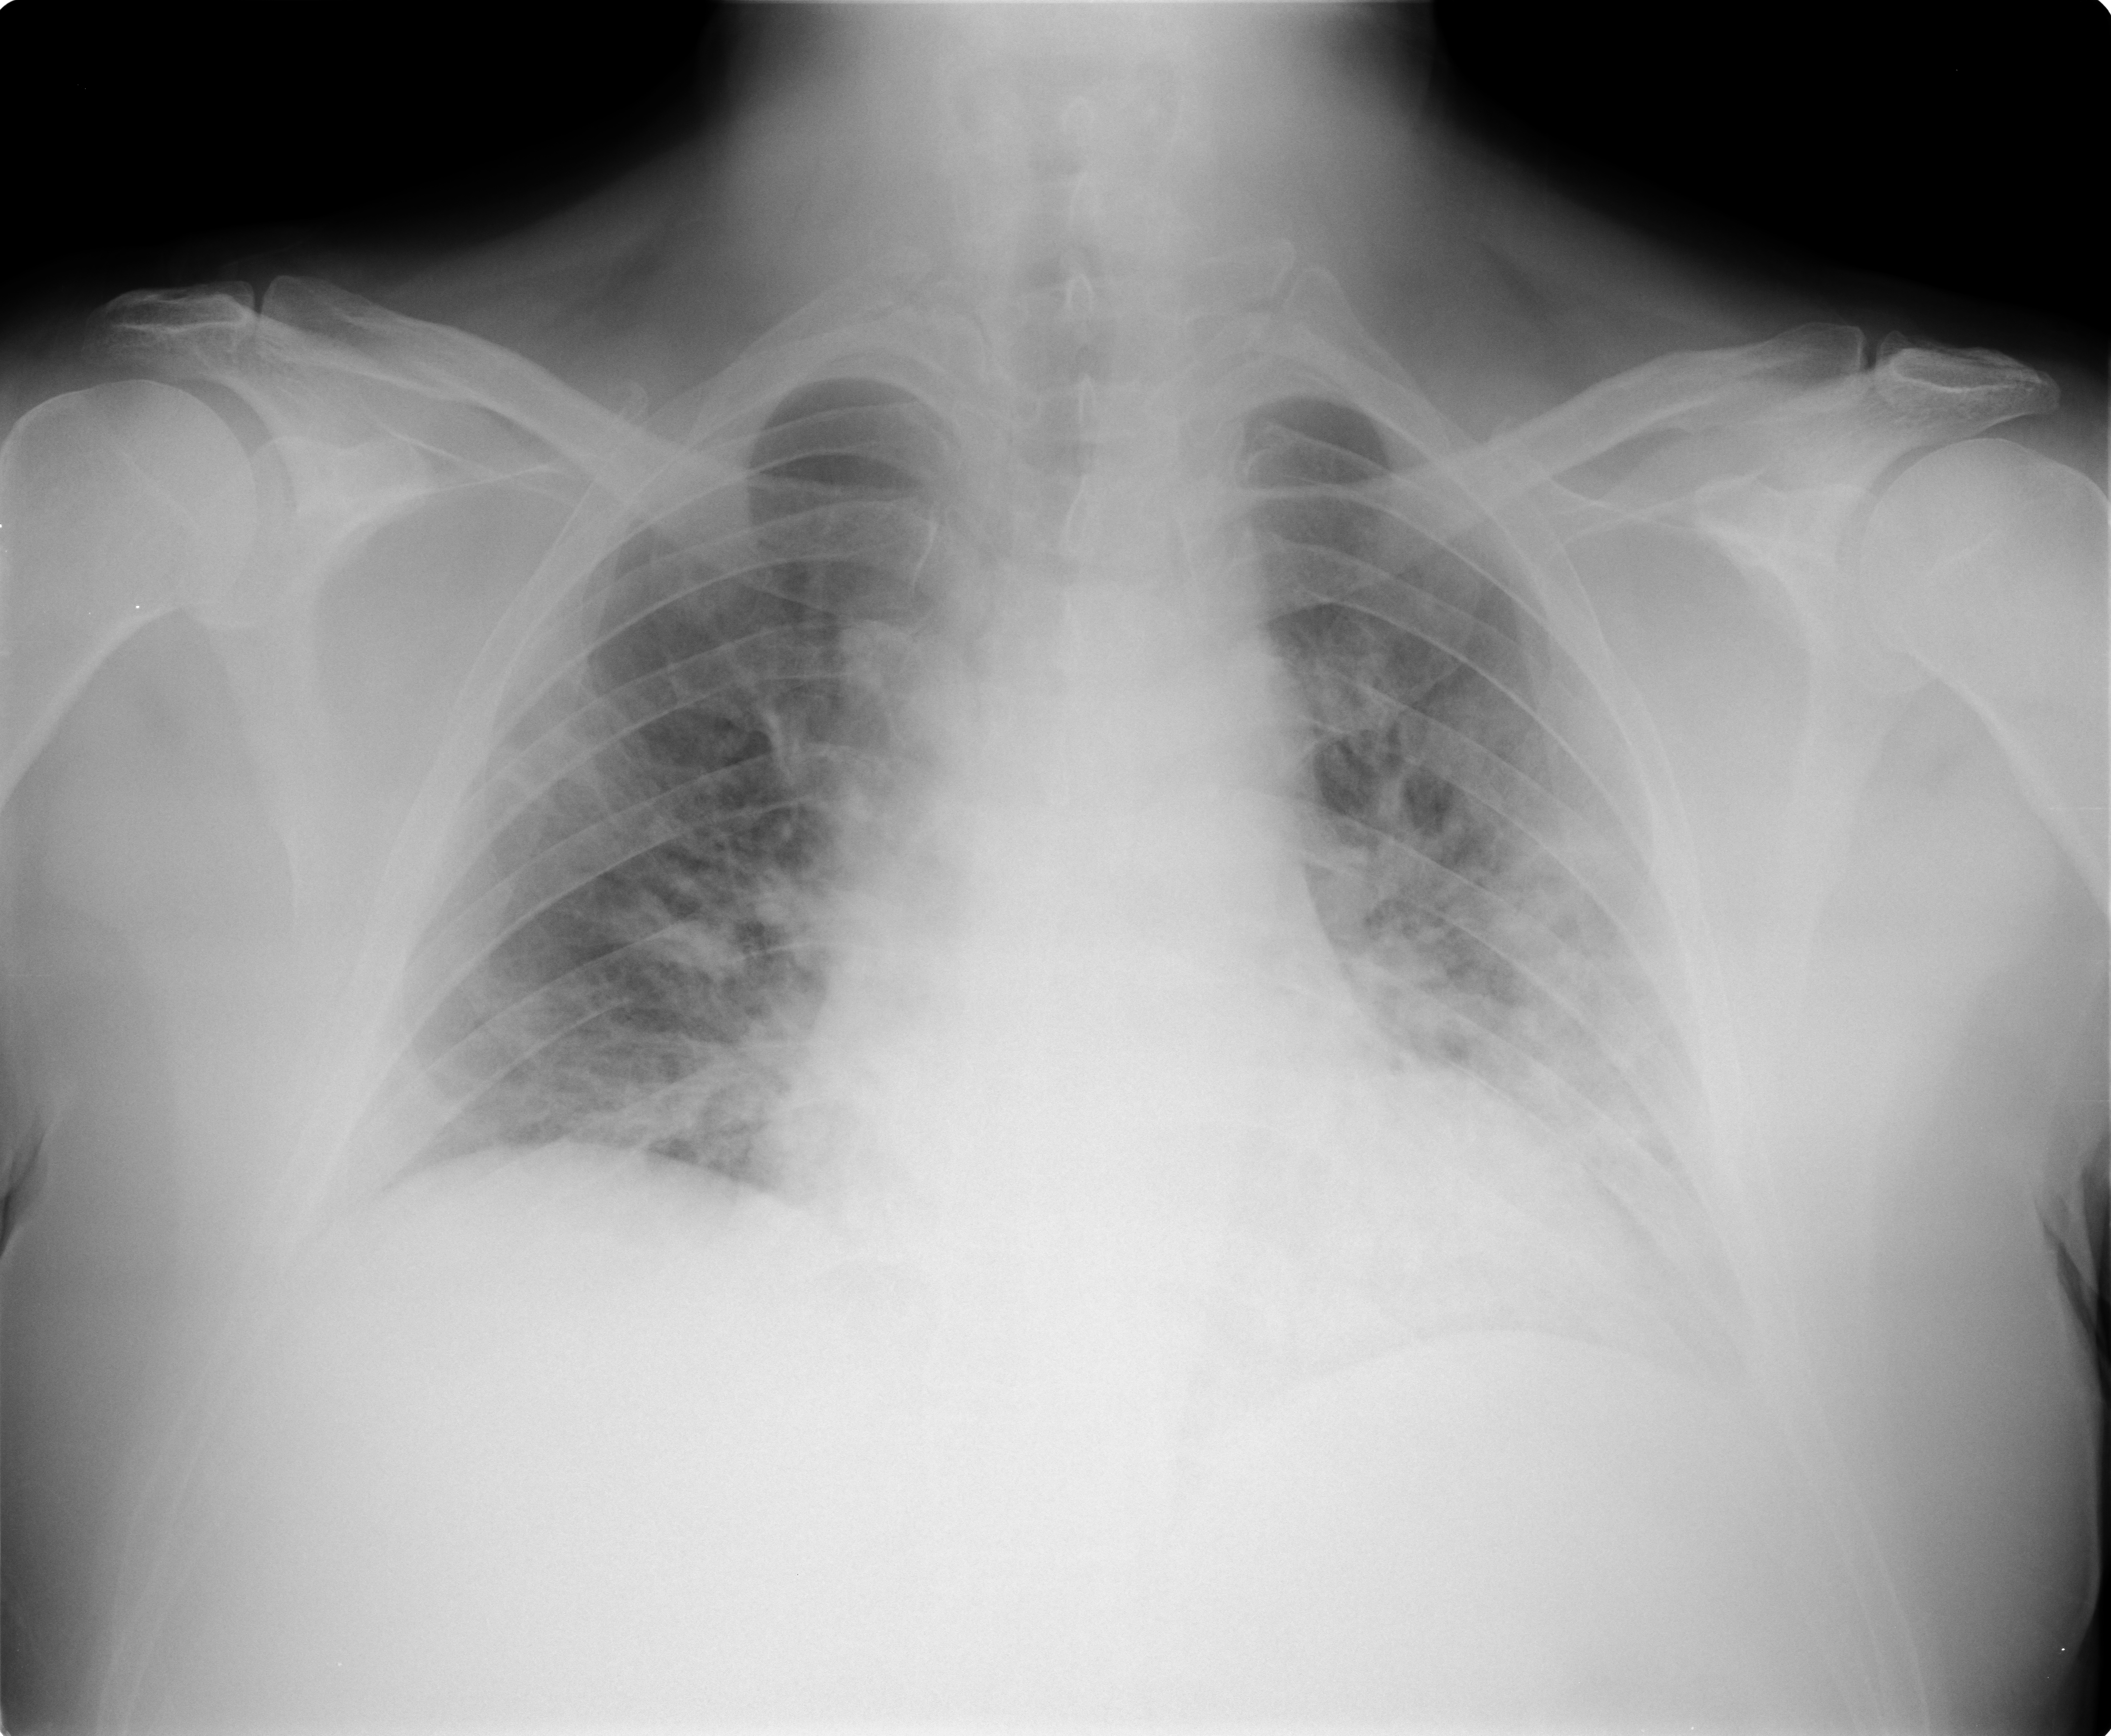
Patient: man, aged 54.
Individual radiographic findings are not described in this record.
This is a radiograph of the chest.
LABORATORY (SARS-CoV-2, nasopharyngeal swab):
Positive (virus detected).
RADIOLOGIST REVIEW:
Abnormal finding present.